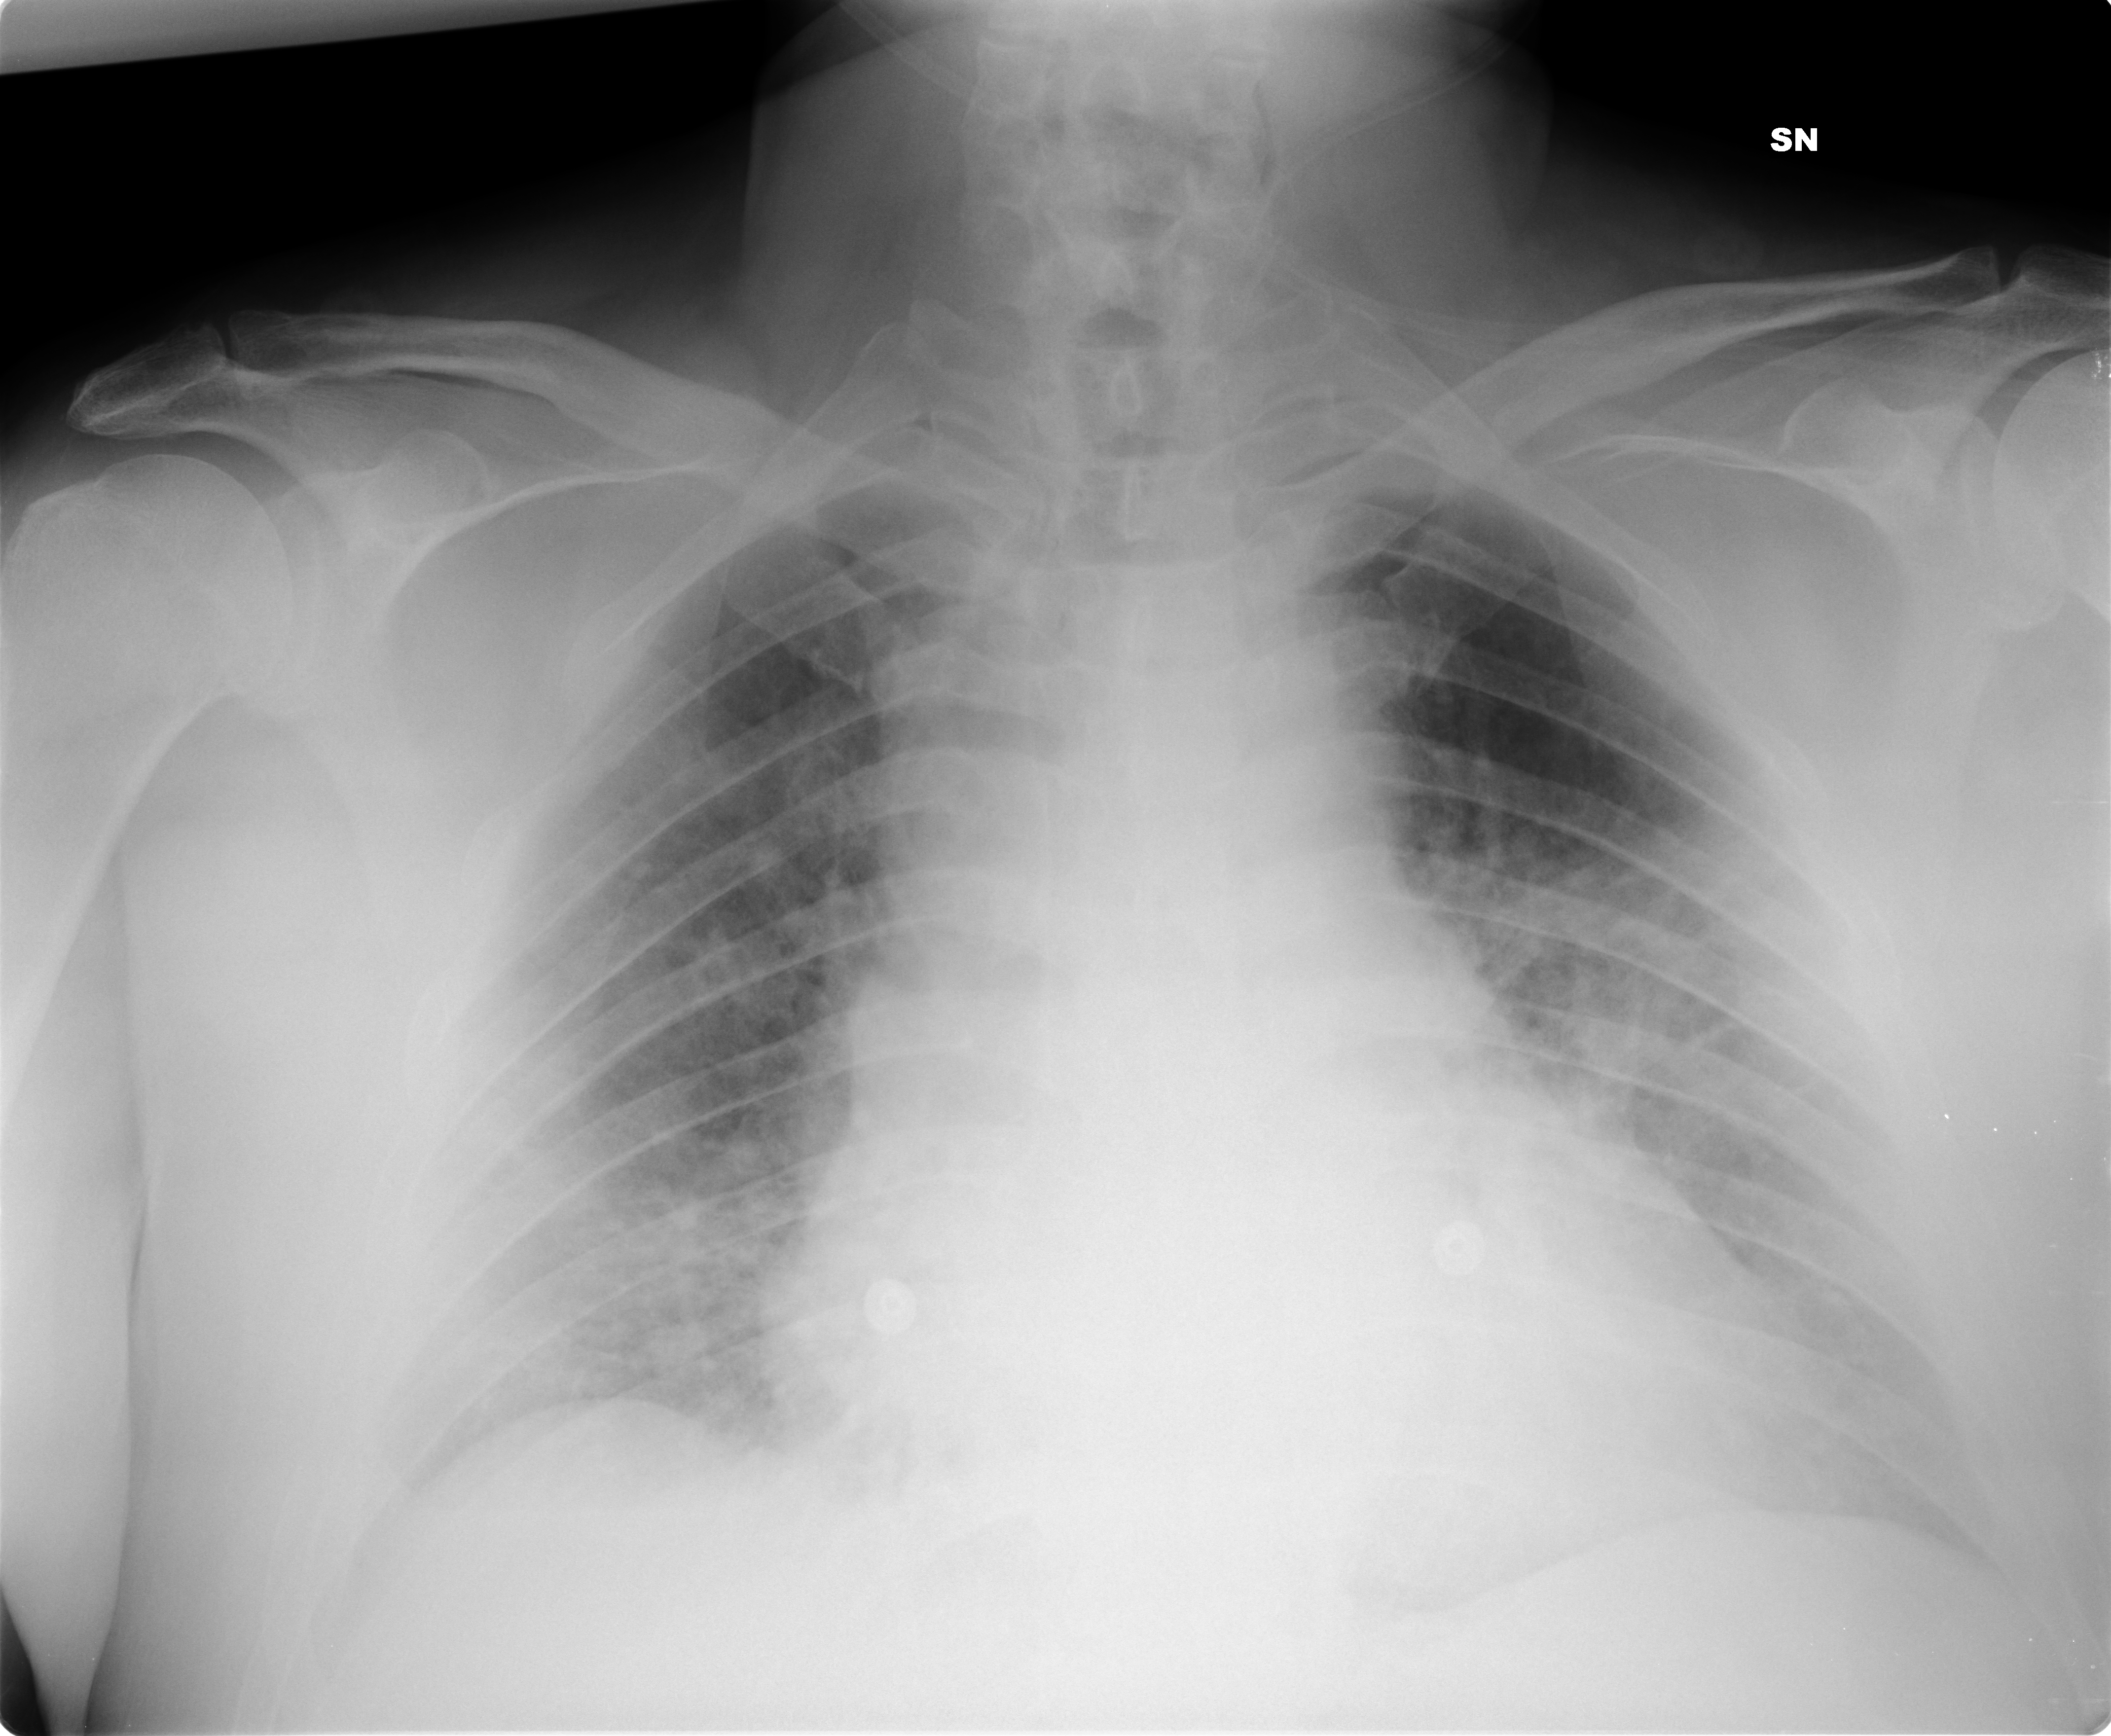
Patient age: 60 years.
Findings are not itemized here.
Study: chest radiograph
Patient sex: male
SARS-CoV-2 swab result: positive (virus detected)
Radiologists' label: abnormal finding present